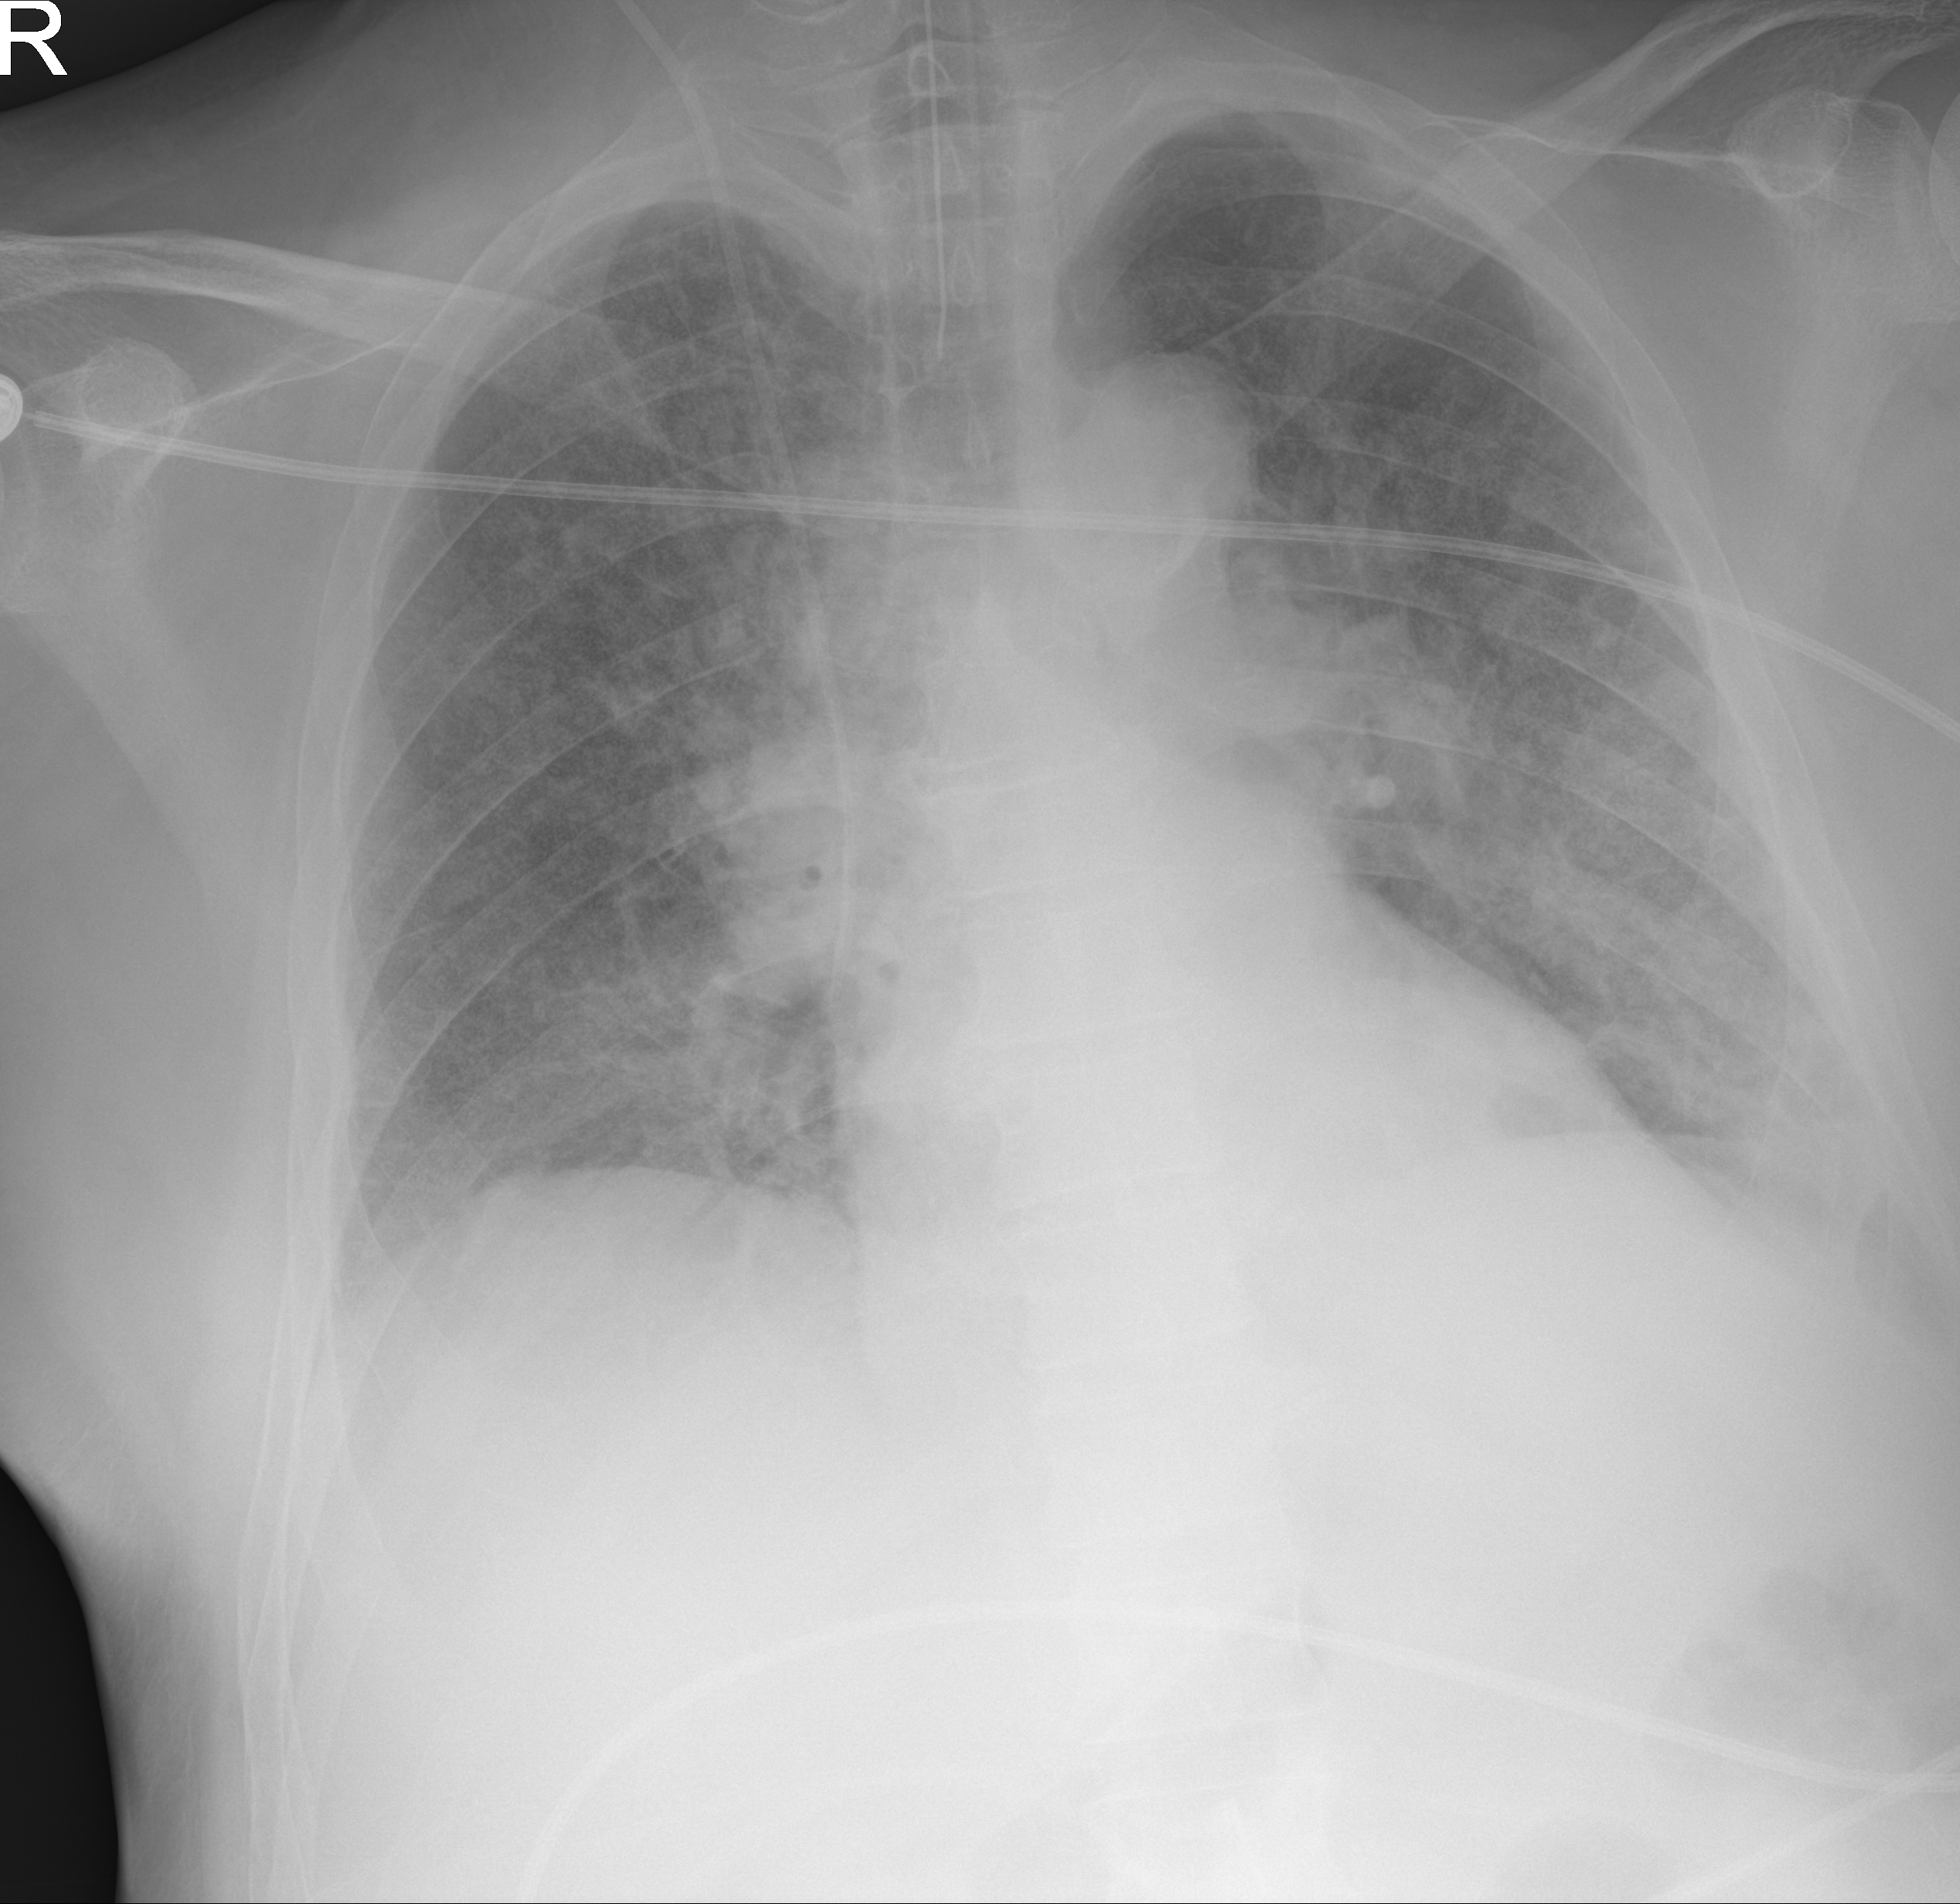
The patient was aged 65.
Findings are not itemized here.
Study: CXR
View: AP
Patient sex: male
SARS-CoV-2 swab result: positive